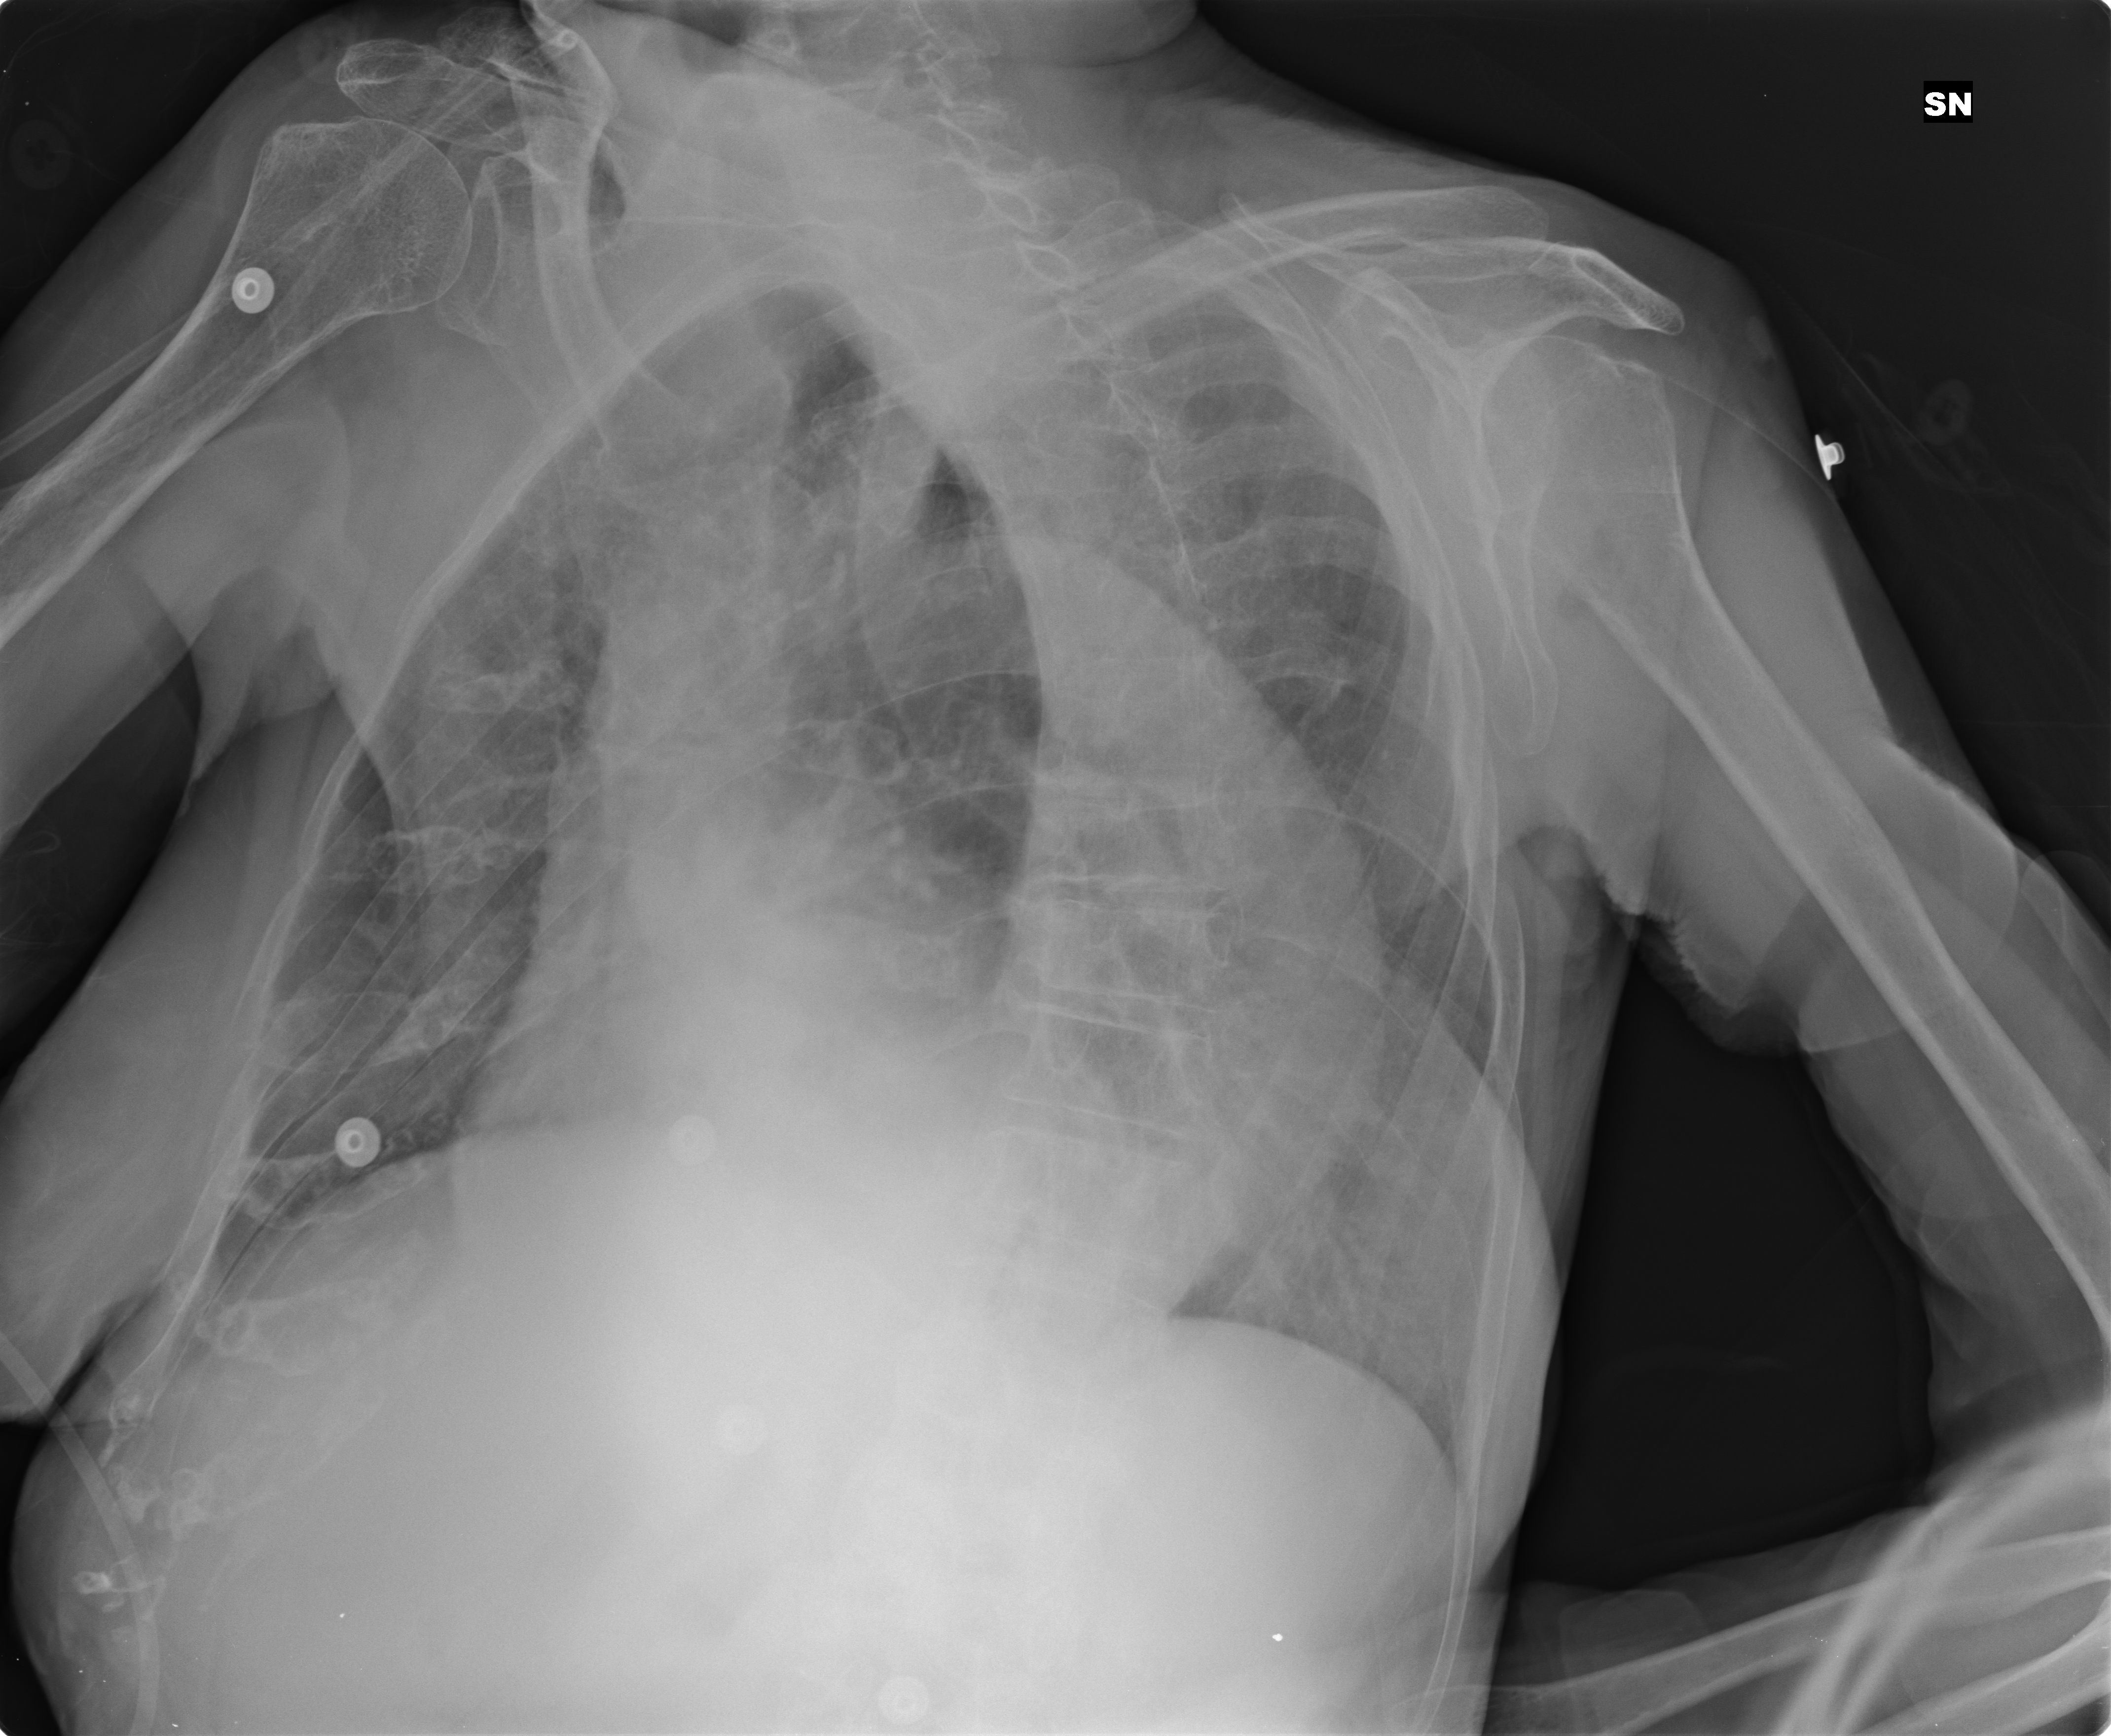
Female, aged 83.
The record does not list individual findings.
Plain film of the chest.
Radiologists classed the examination as showing no apparent lung pathology.
The patient tested negative for COVID-19 on a nasopharyngeal swab.